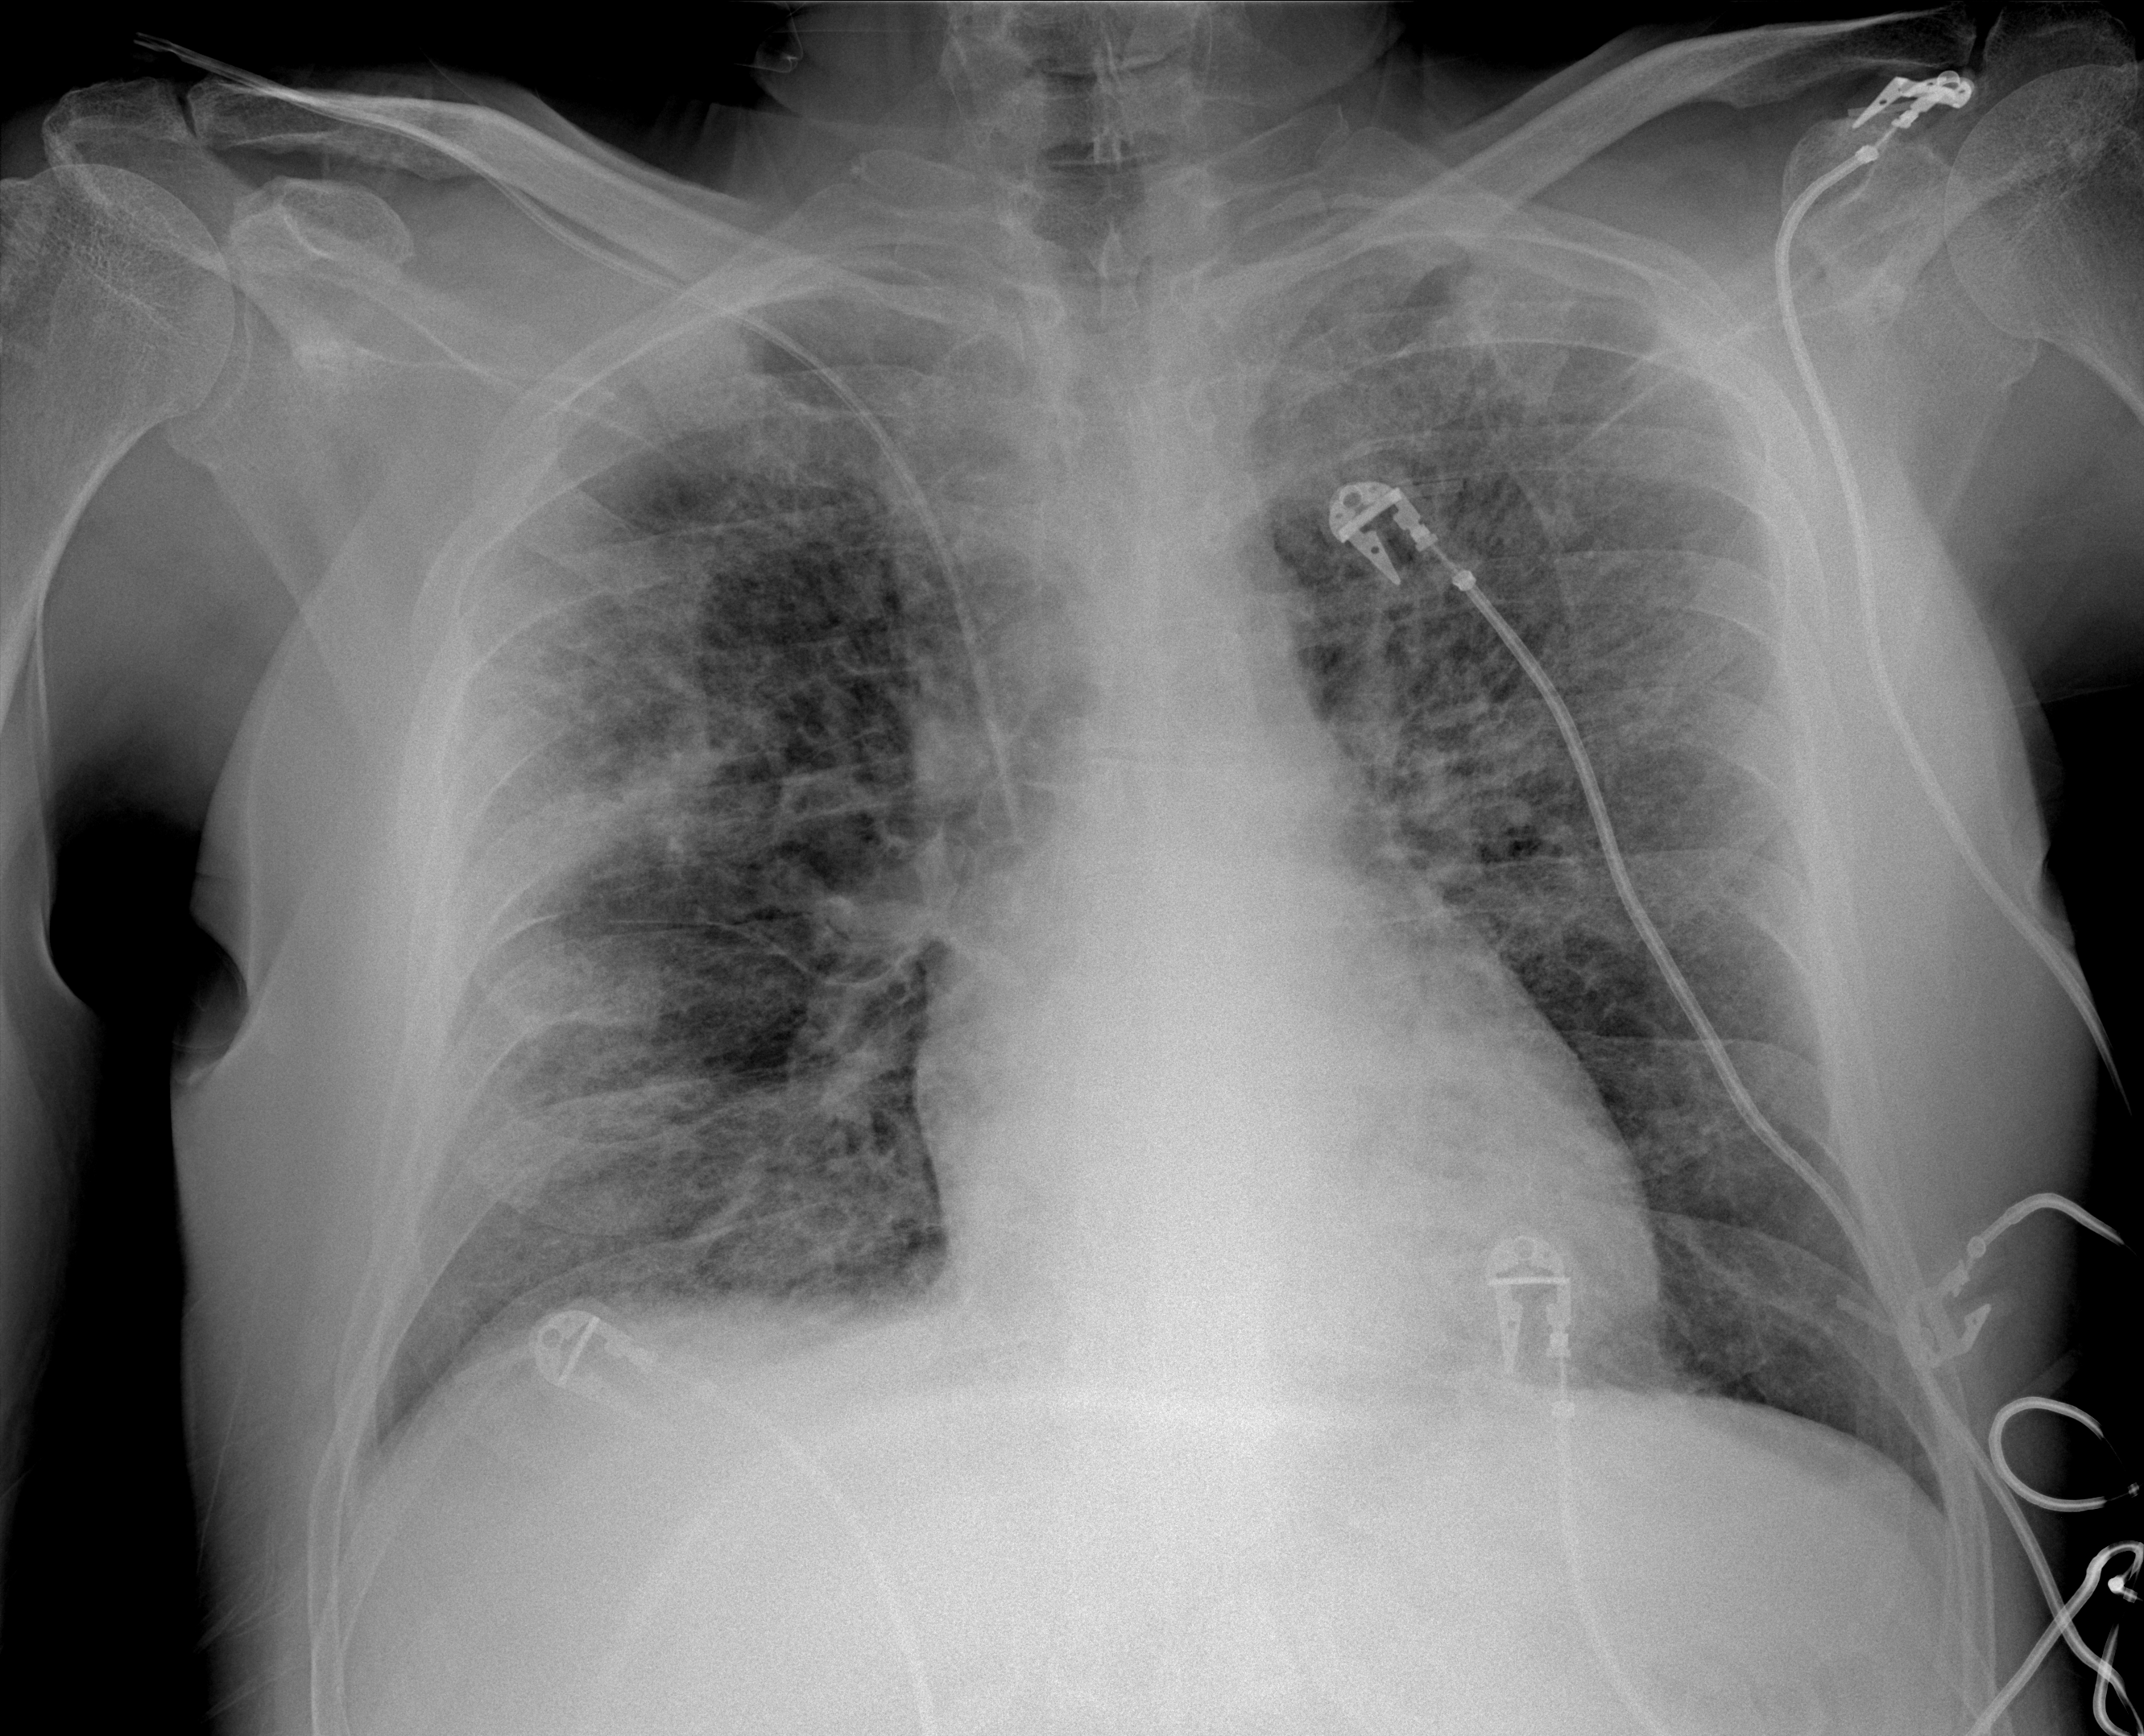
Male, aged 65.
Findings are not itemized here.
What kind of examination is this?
CXR, anteroposterior (AP).
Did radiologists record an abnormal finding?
Yes. A radiological abnormality was recorded on review by radiologists.
The patient tested positive for COVID-19 on a nasopharyngeal swab.